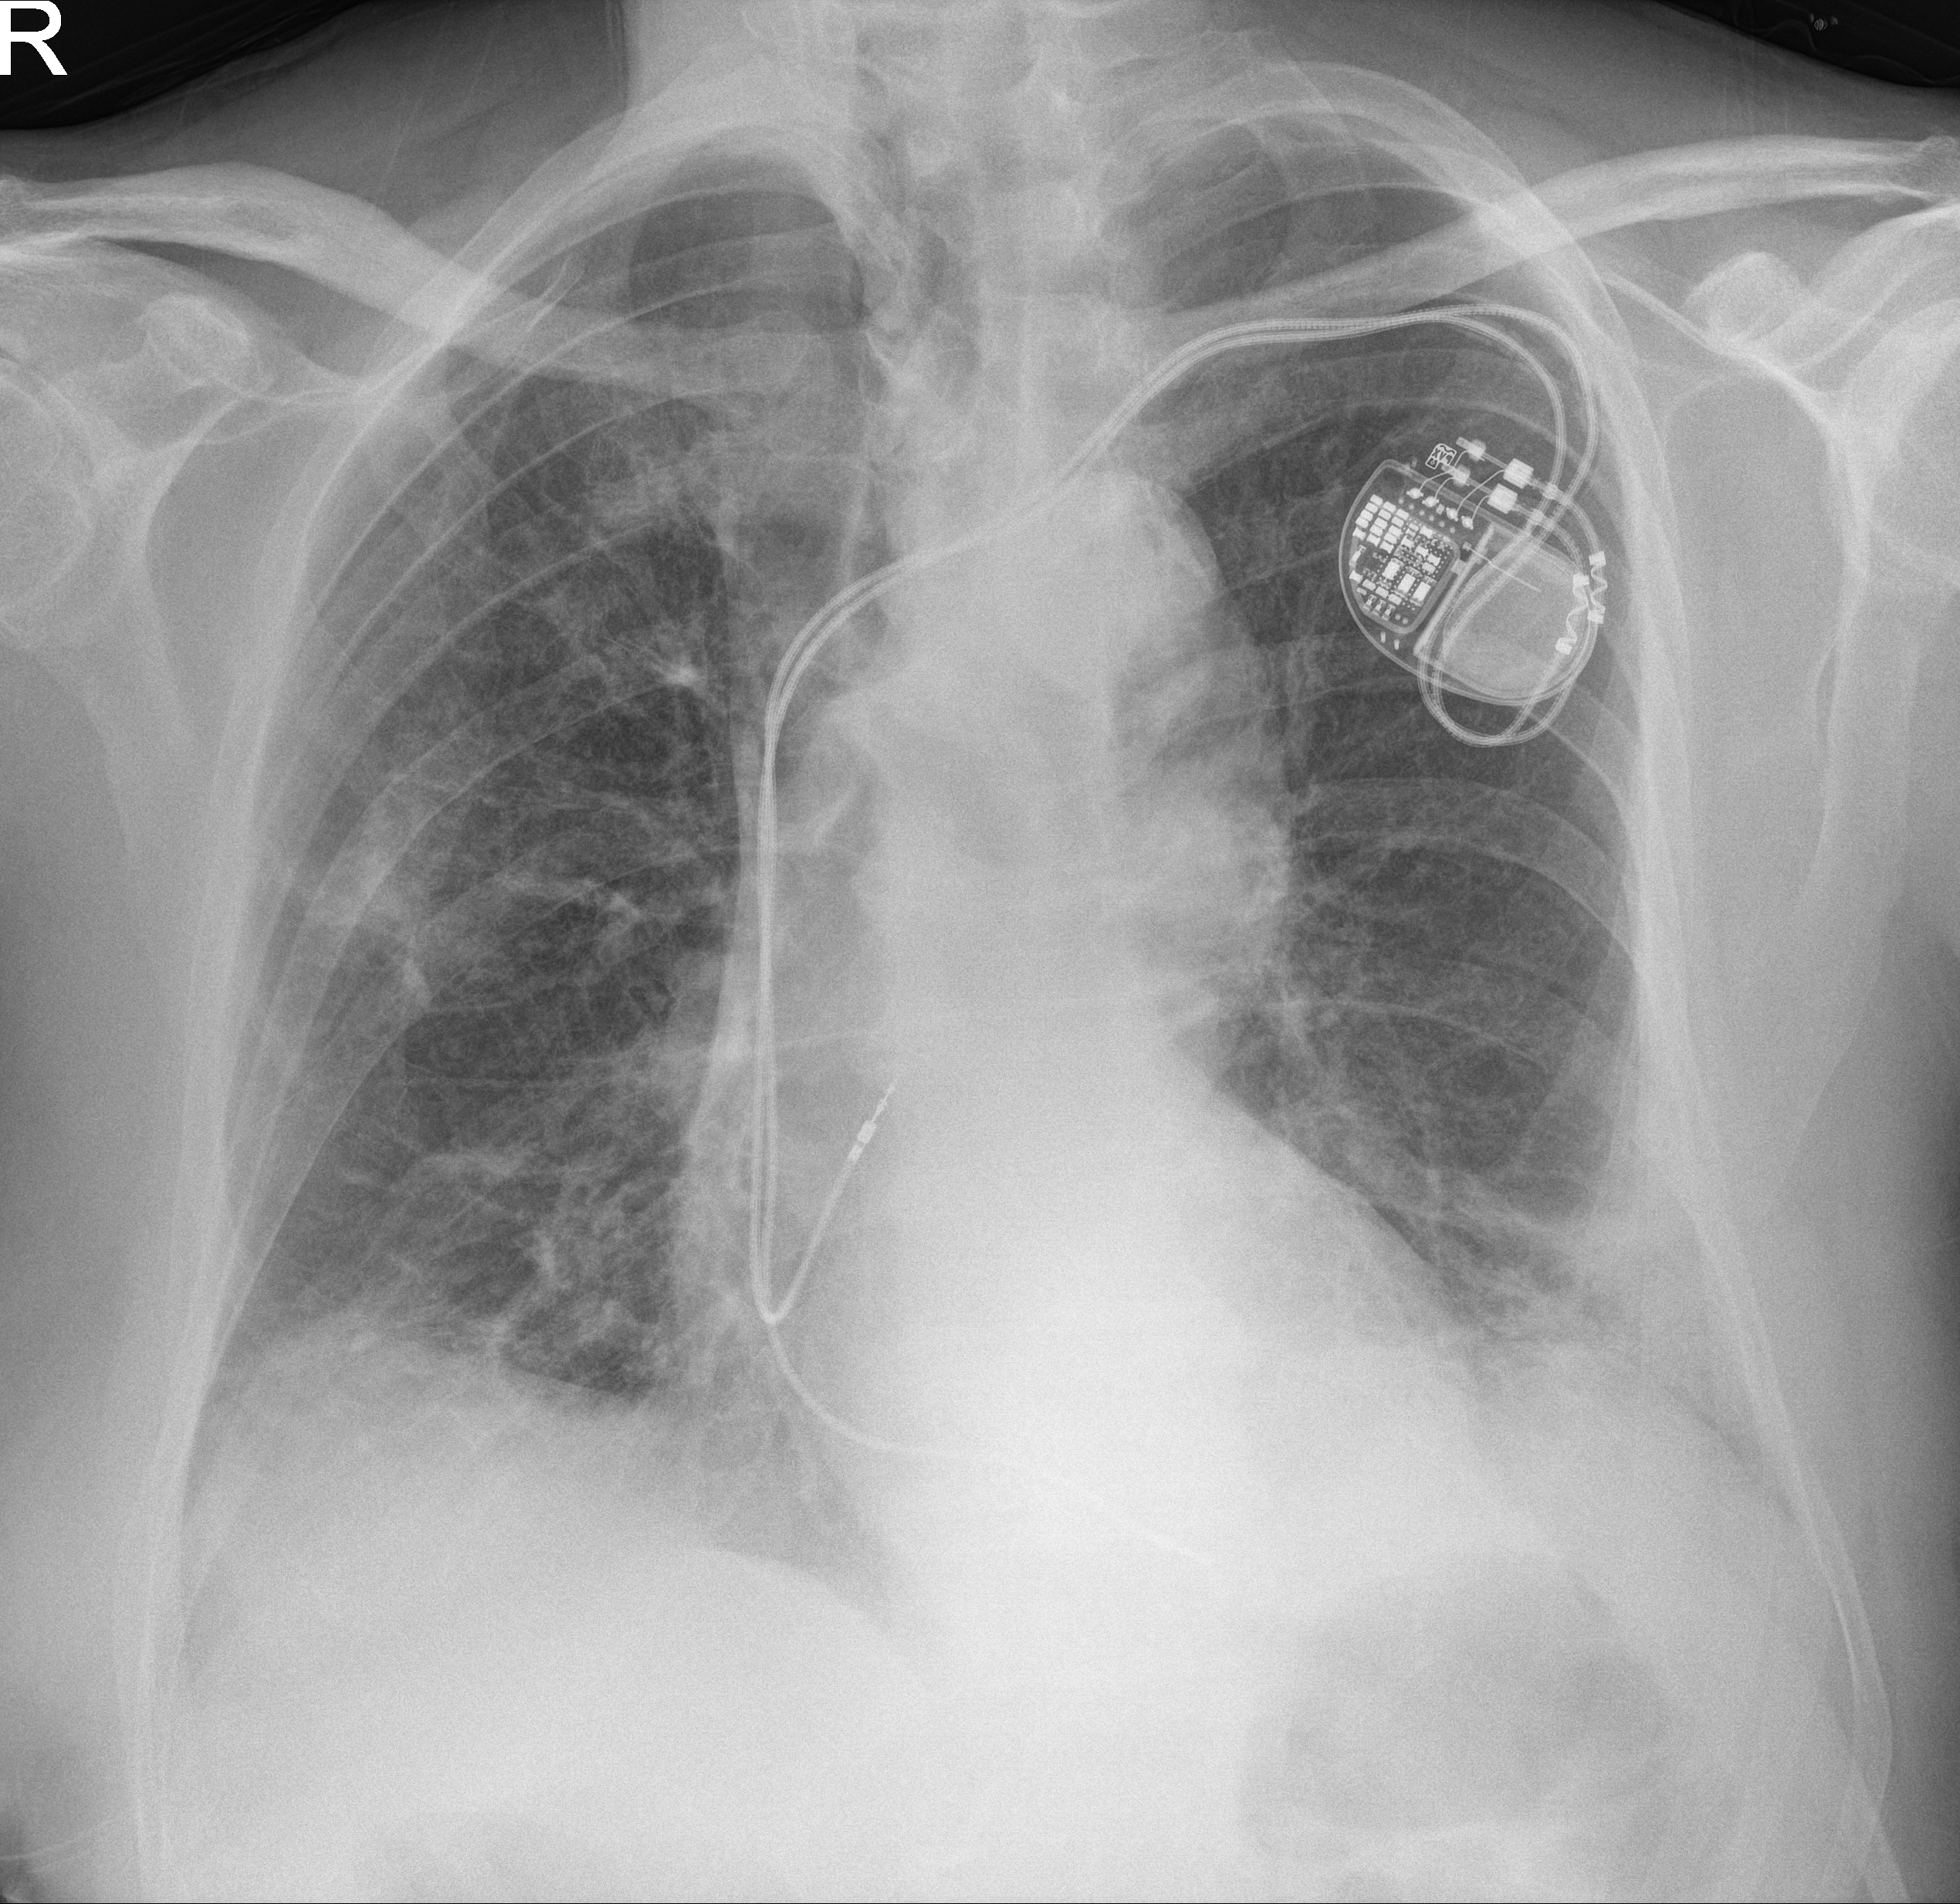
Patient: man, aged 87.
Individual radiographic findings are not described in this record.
Chest radiograph.
Laboratory testing of a nasopharyngeal swab was positive for SARS-CoV-2.